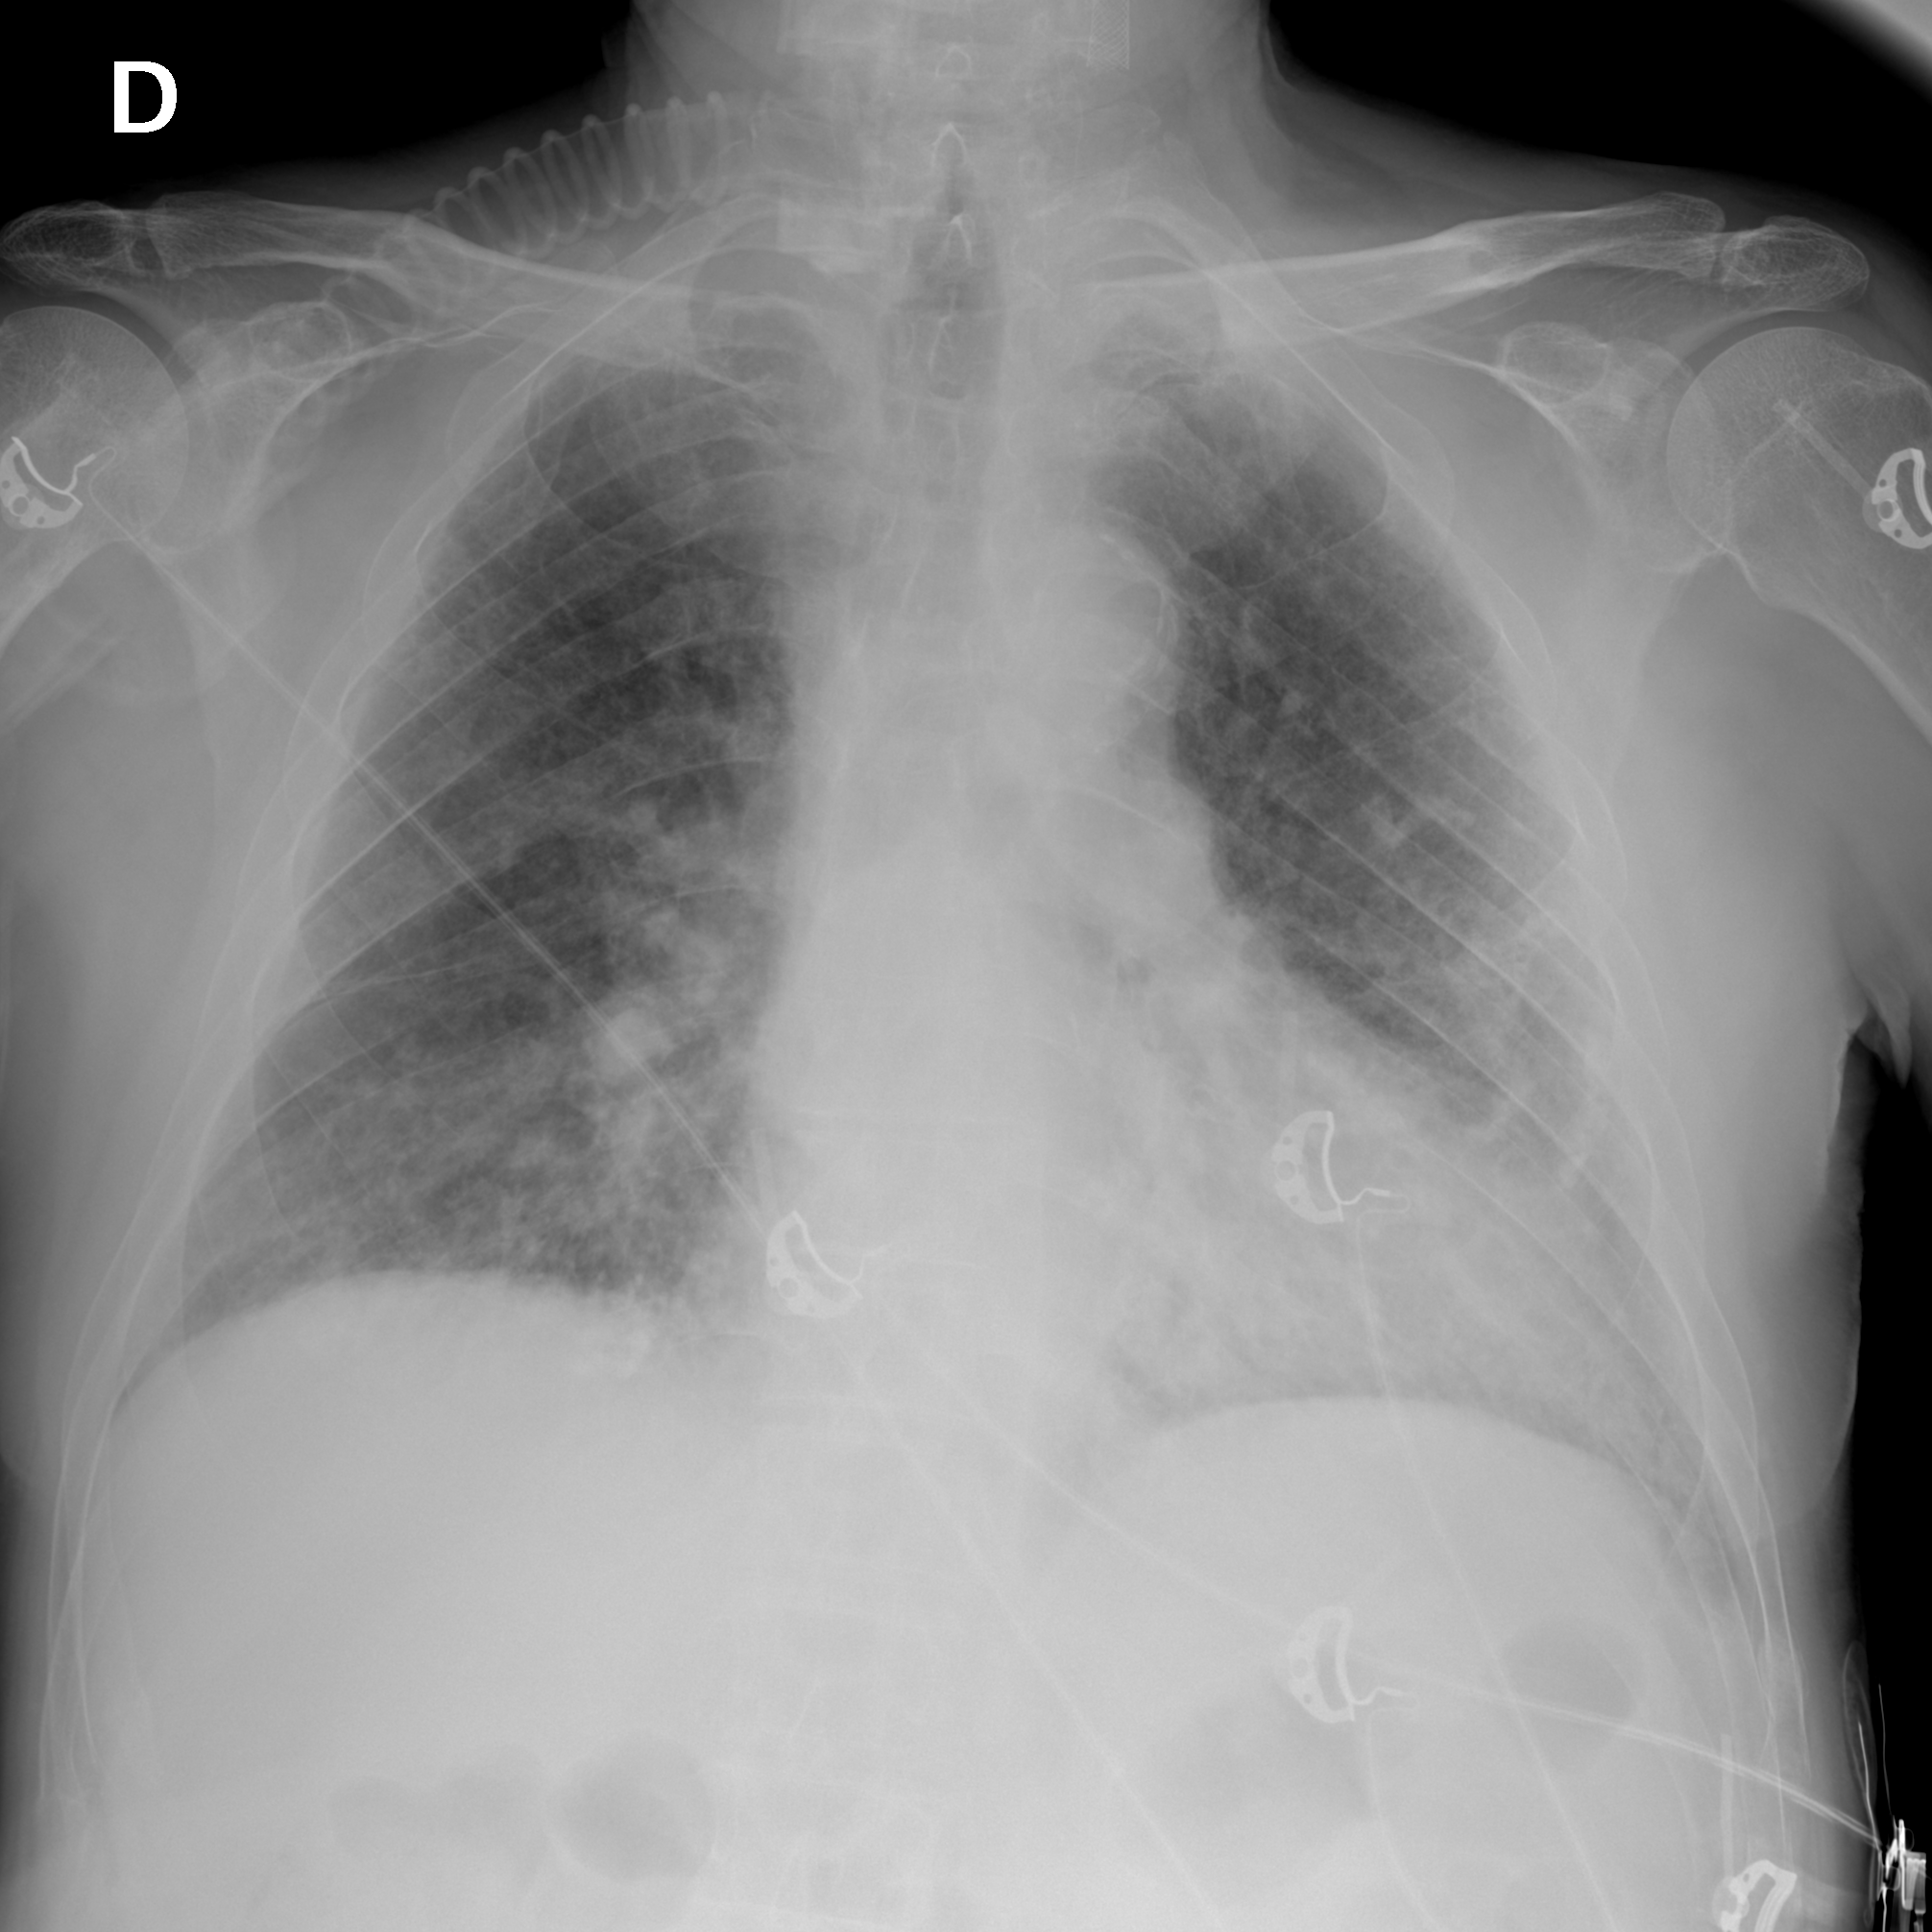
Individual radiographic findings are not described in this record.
This is a chest radiograph in the AP projection.
LABORATORY (SARS-CoV-2, nasopharyngeal swab):
Positive (virus detected).